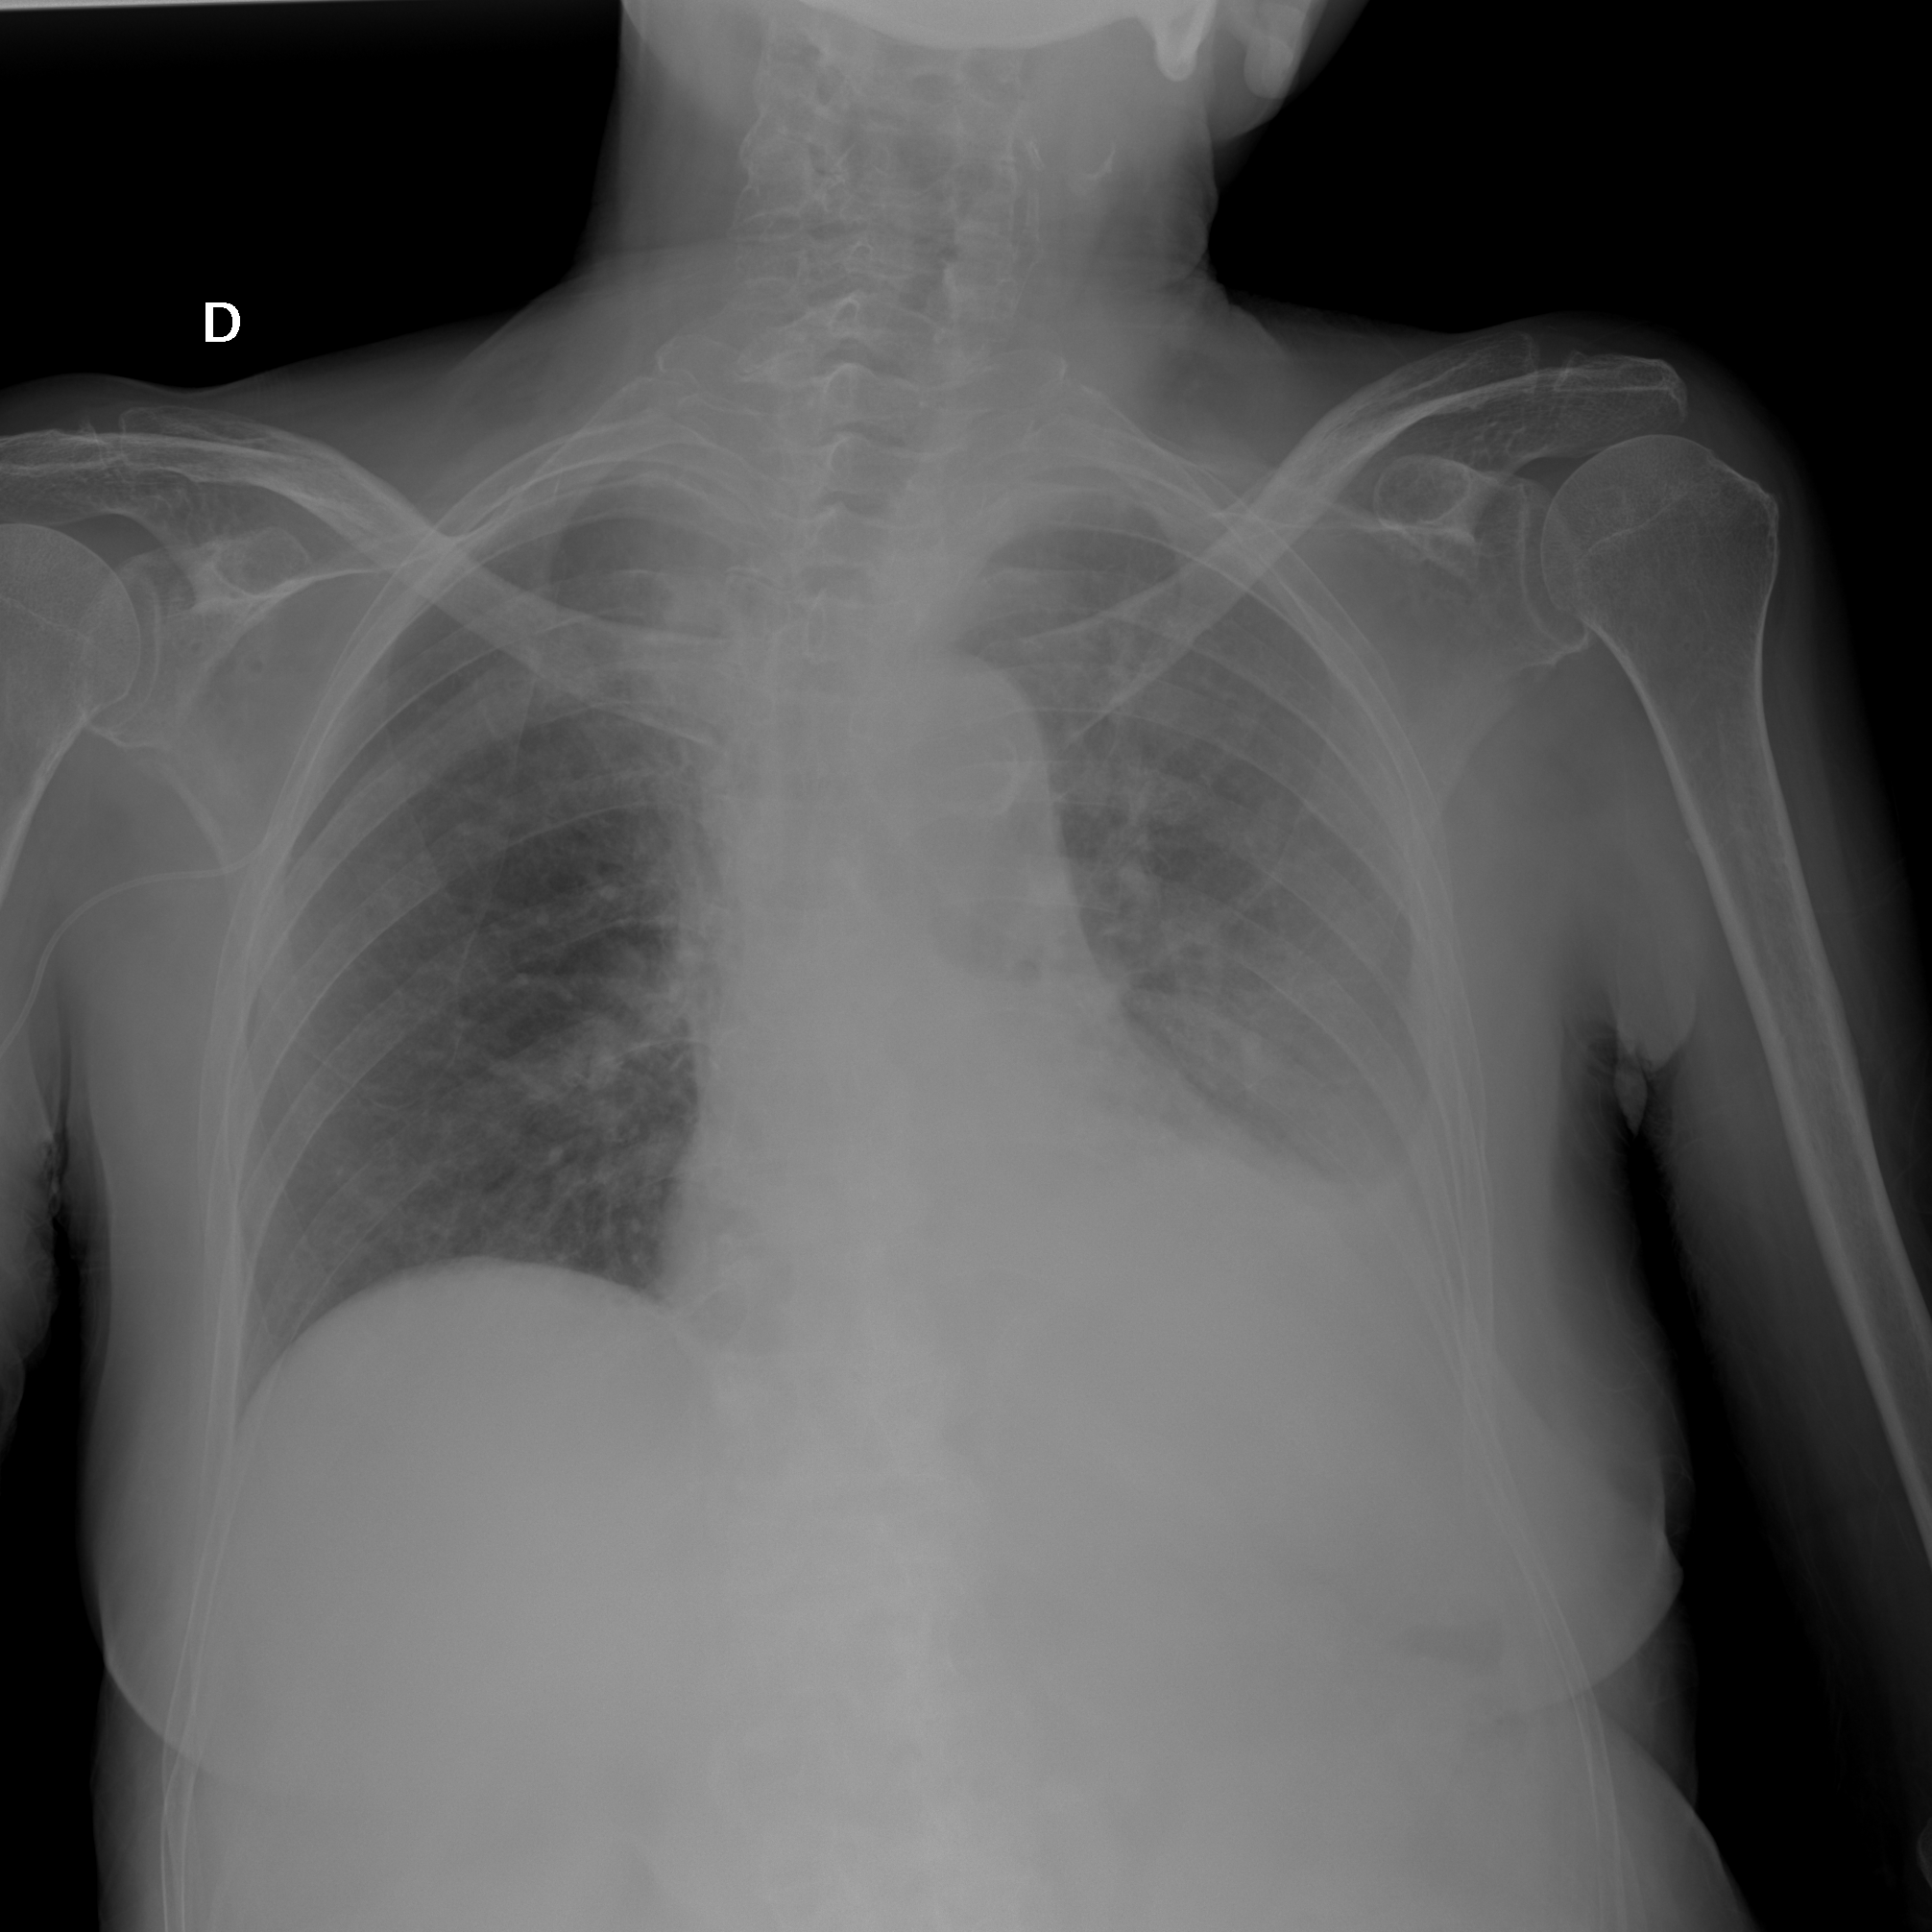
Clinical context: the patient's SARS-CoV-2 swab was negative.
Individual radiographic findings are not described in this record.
Plain film of the chest, AP (anteroposterior) view.
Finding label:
Abnormal finding present.